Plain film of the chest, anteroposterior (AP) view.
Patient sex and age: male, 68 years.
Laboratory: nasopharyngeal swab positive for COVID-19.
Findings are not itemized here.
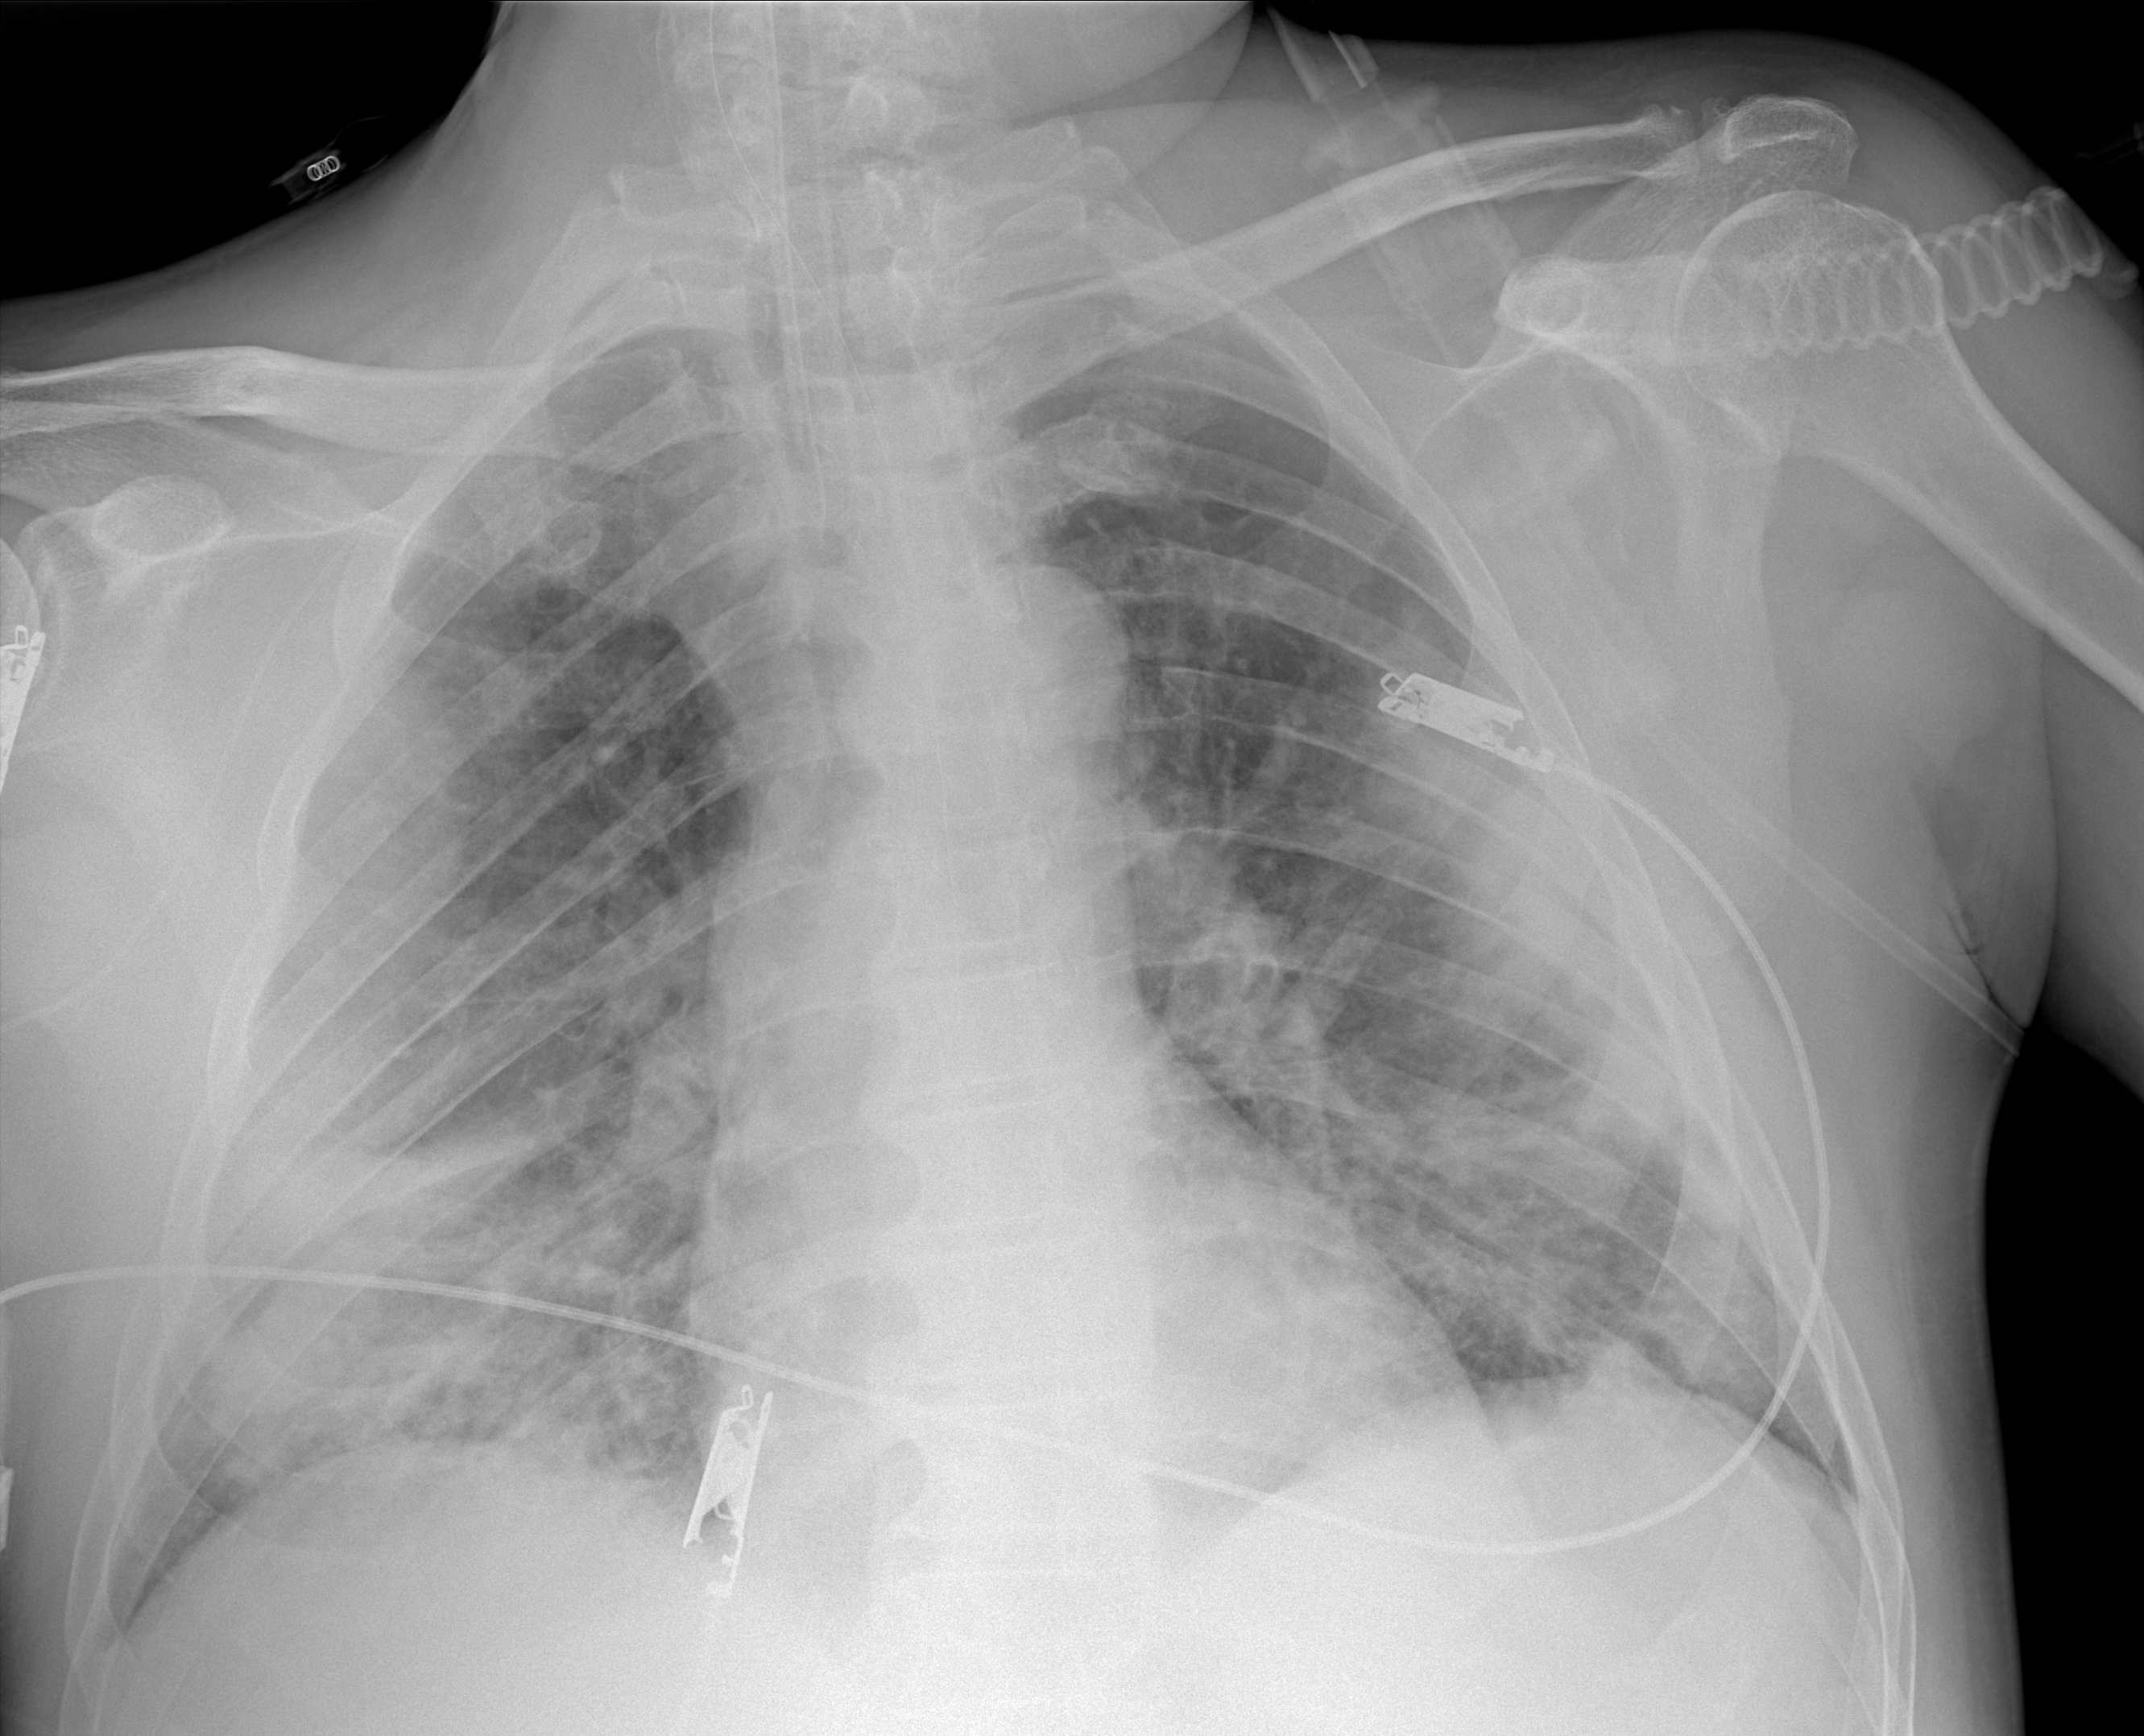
On radiologist review, at least one radiological finding was present.